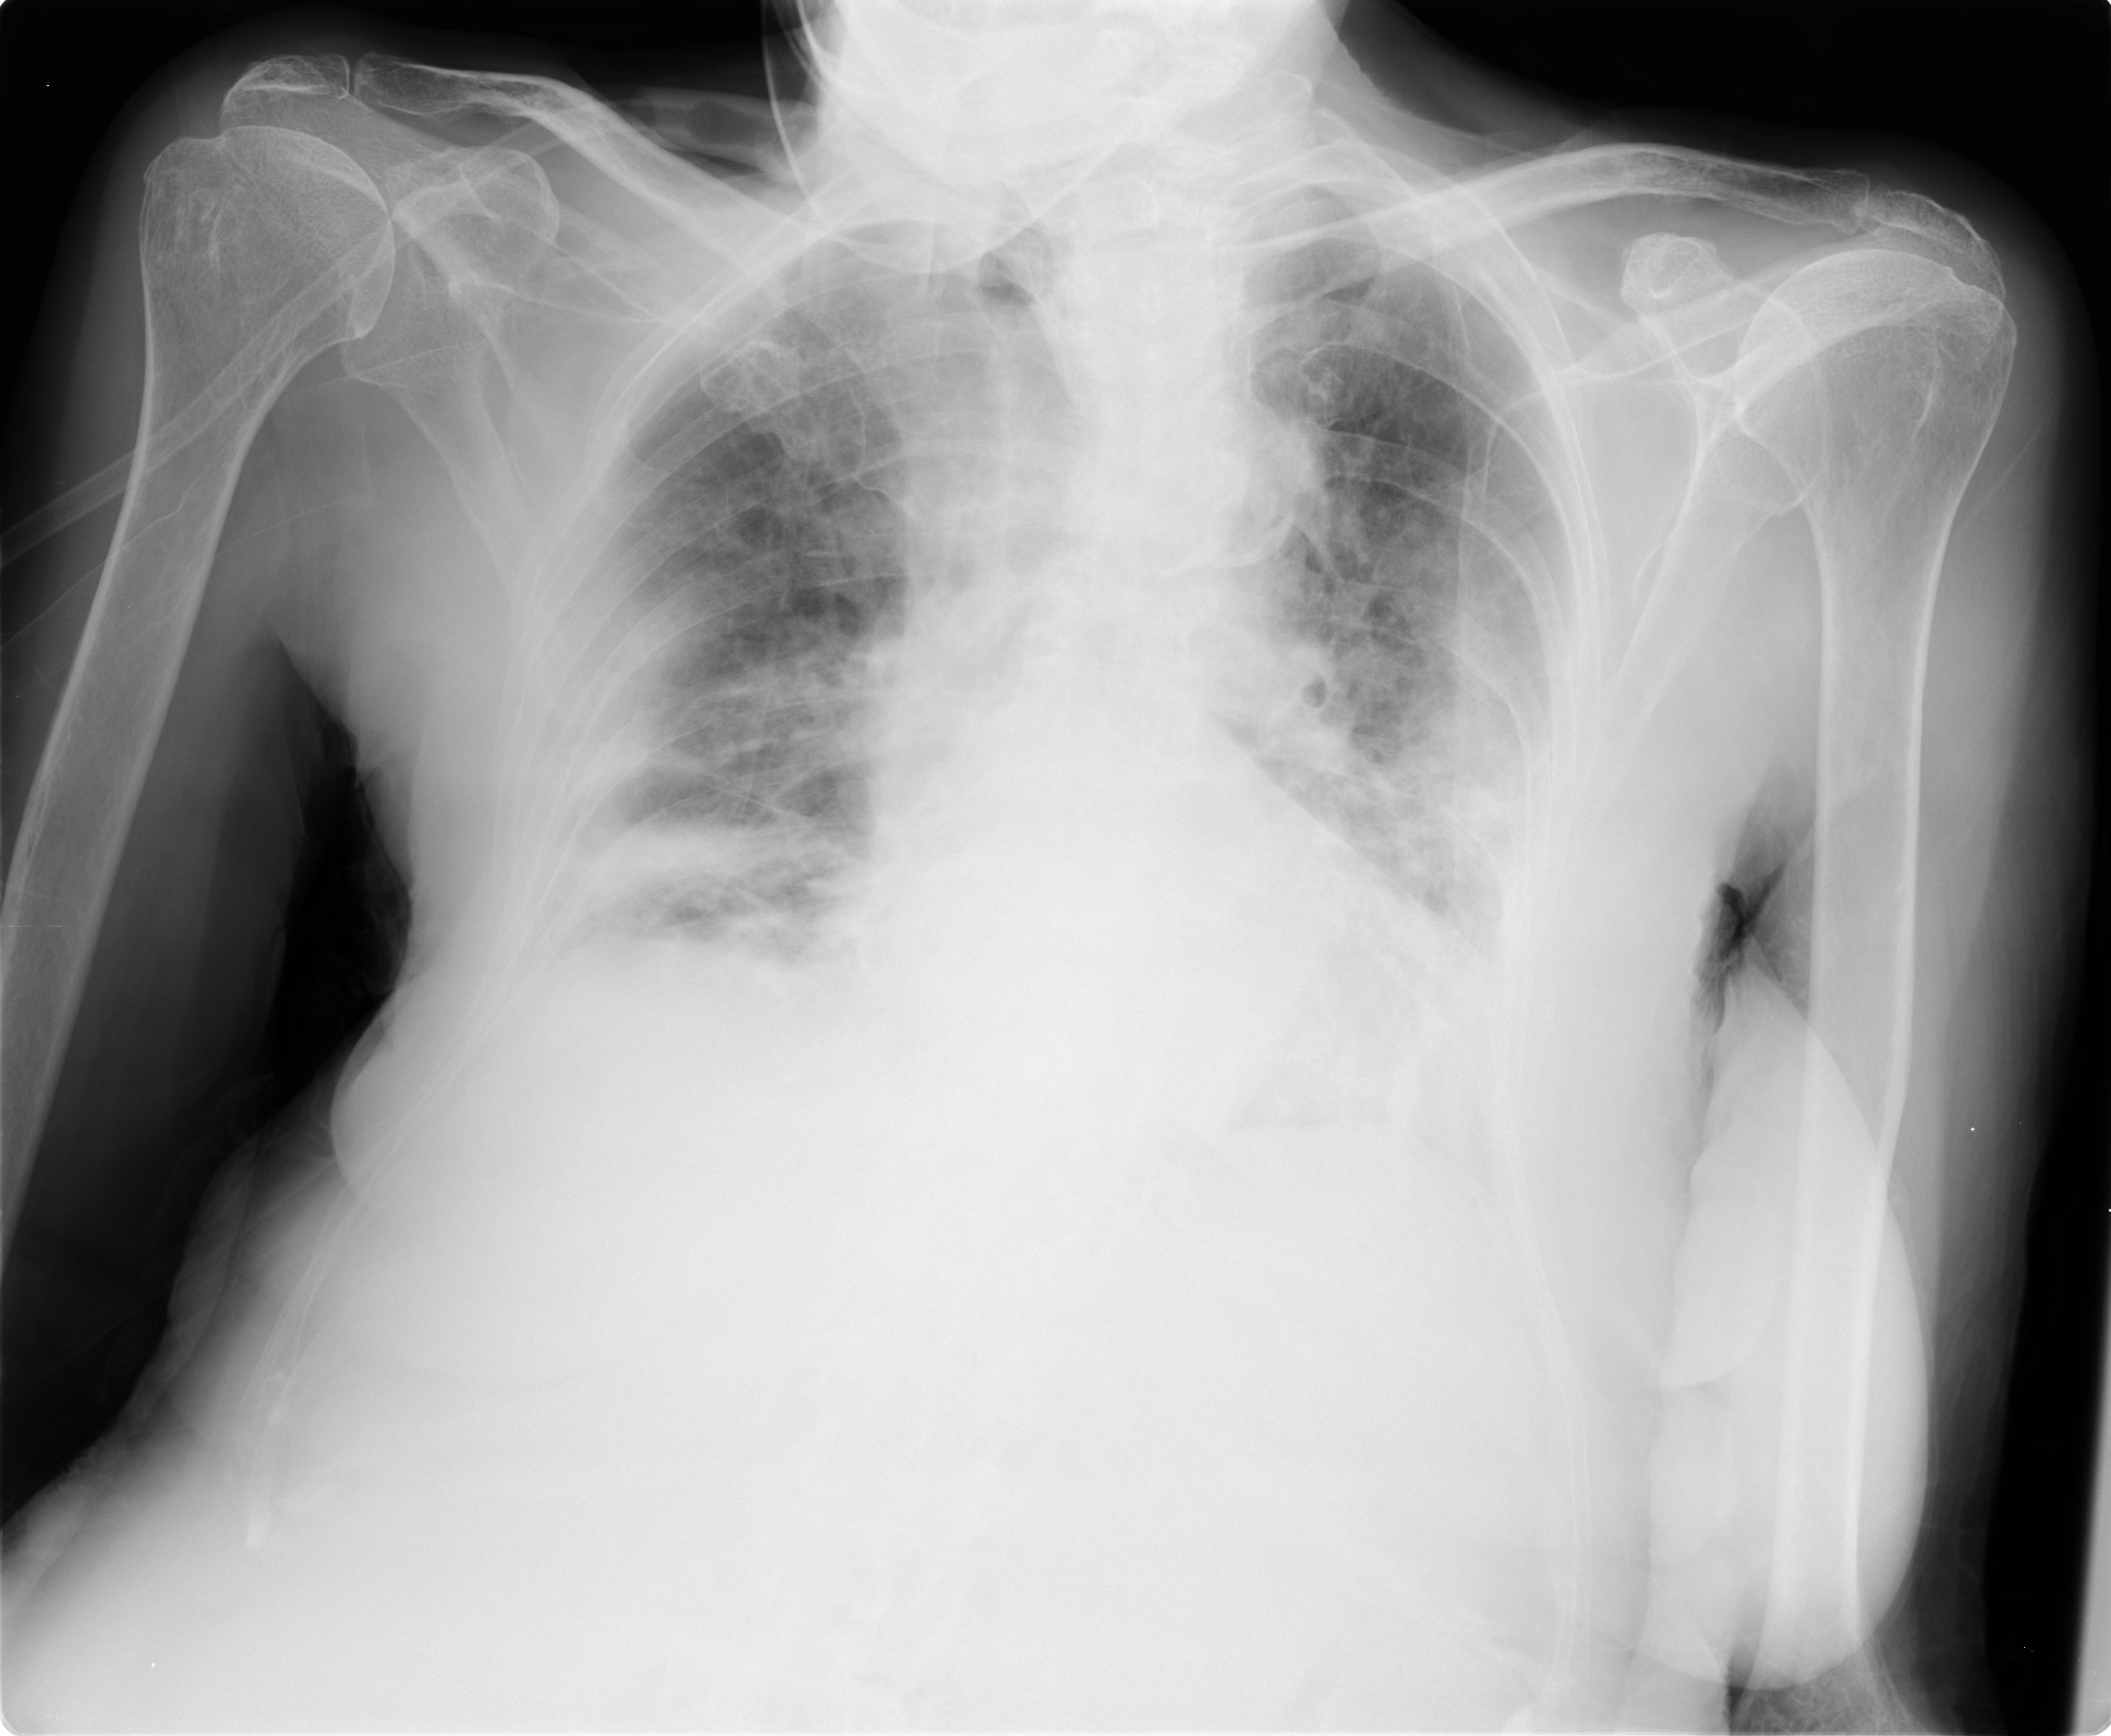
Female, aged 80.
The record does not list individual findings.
Chest radiograph.
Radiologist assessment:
Abnormal (finding recorded).
SARS-CoV-2 swab:
Positive.